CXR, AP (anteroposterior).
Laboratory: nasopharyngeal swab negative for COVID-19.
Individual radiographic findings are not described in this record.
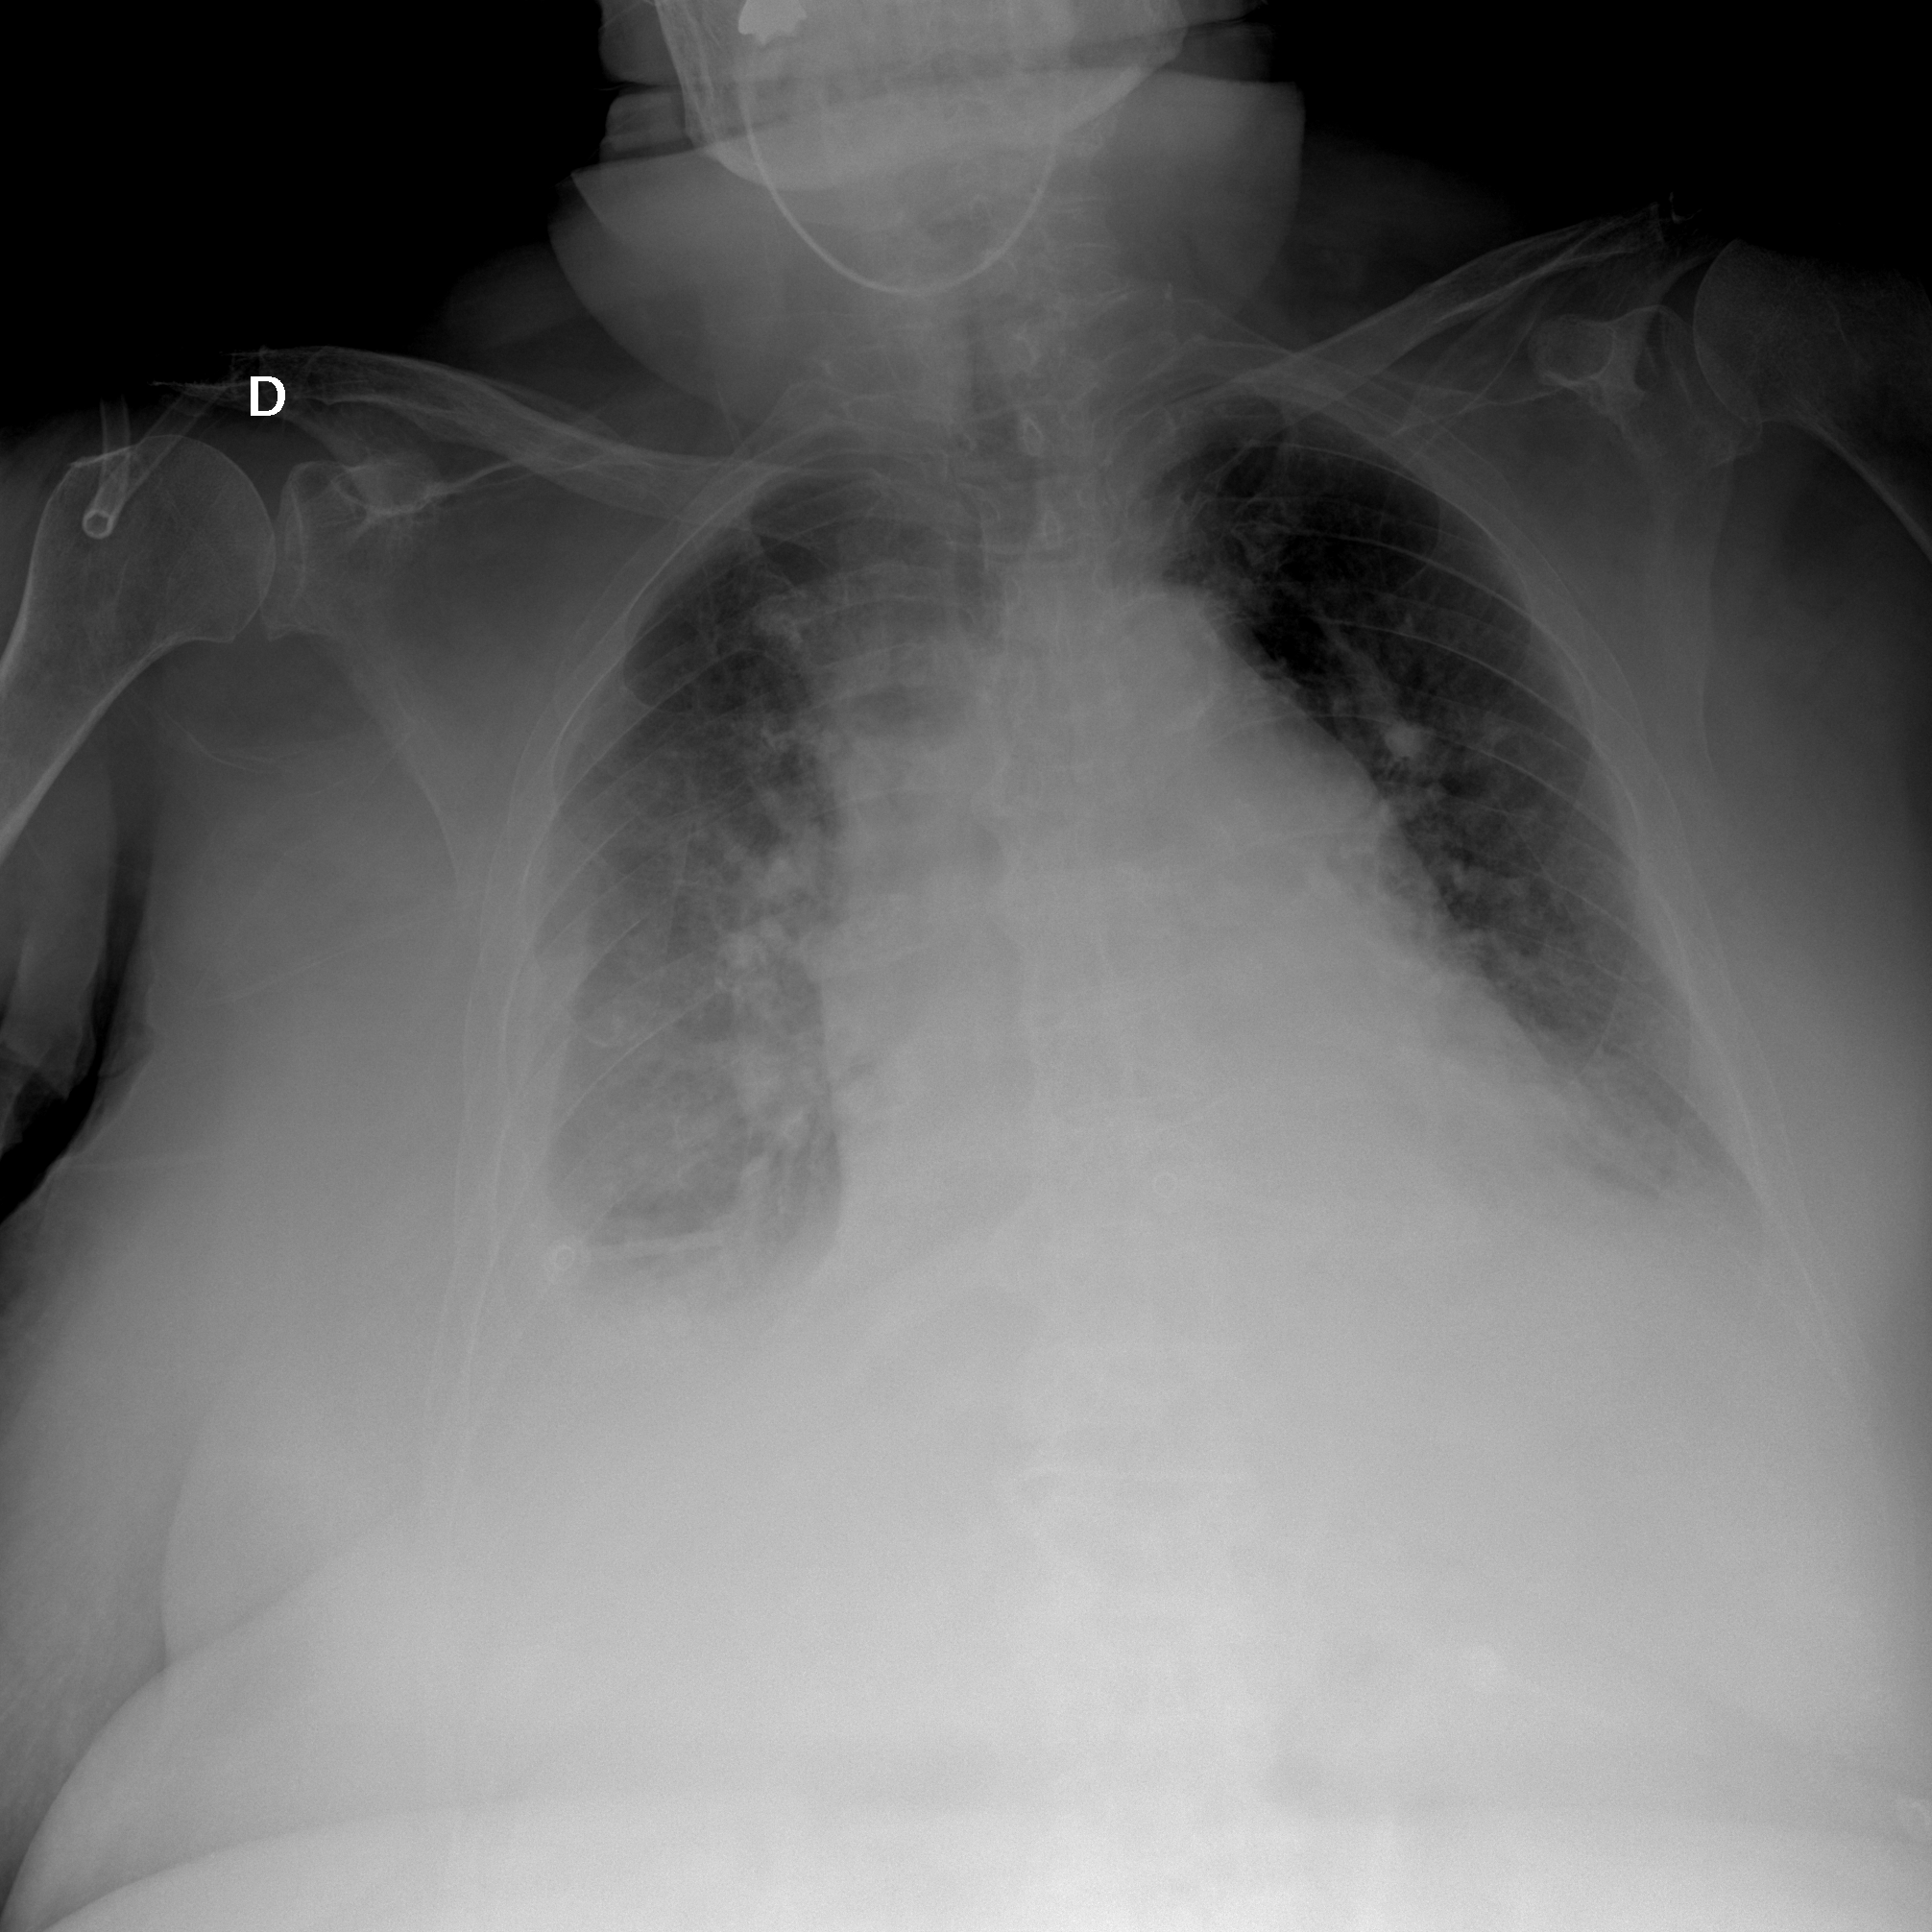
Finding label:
Radiological finding recorded.